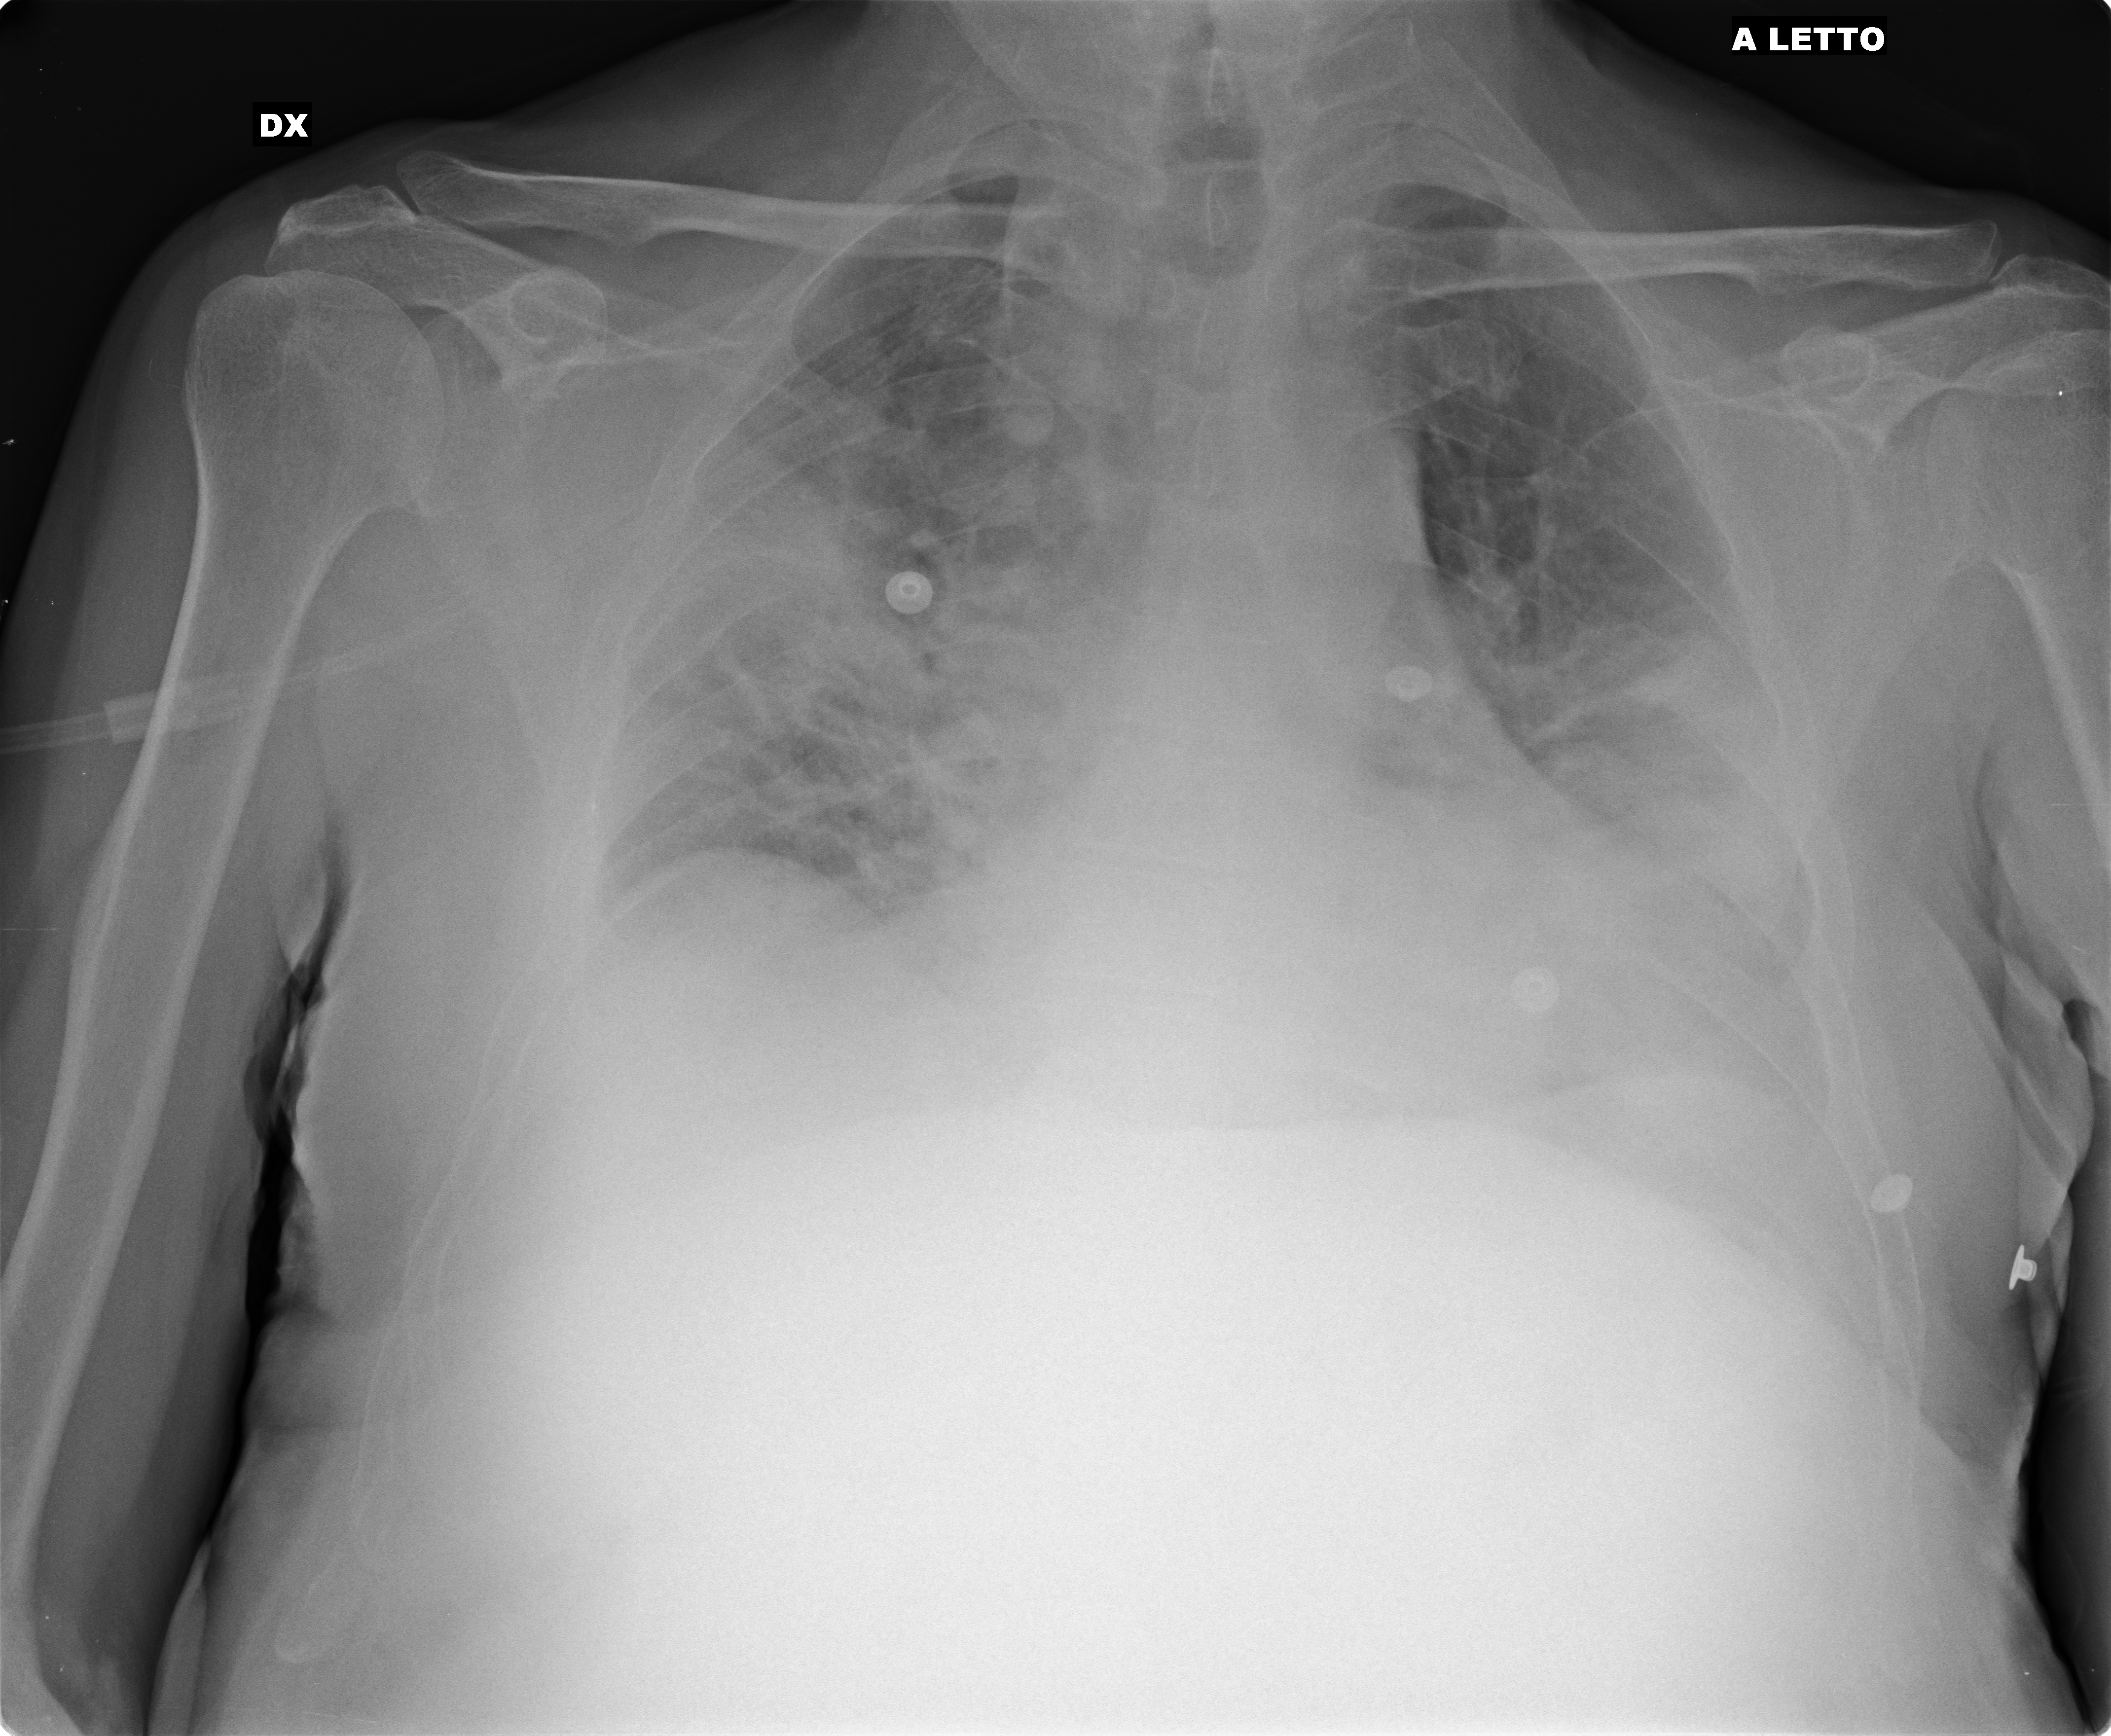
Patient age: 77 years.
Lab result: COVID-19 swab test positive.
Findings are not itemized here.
Examination: chest radiograph
Sex: male
Radiologist review: abnormal (finding recorded)